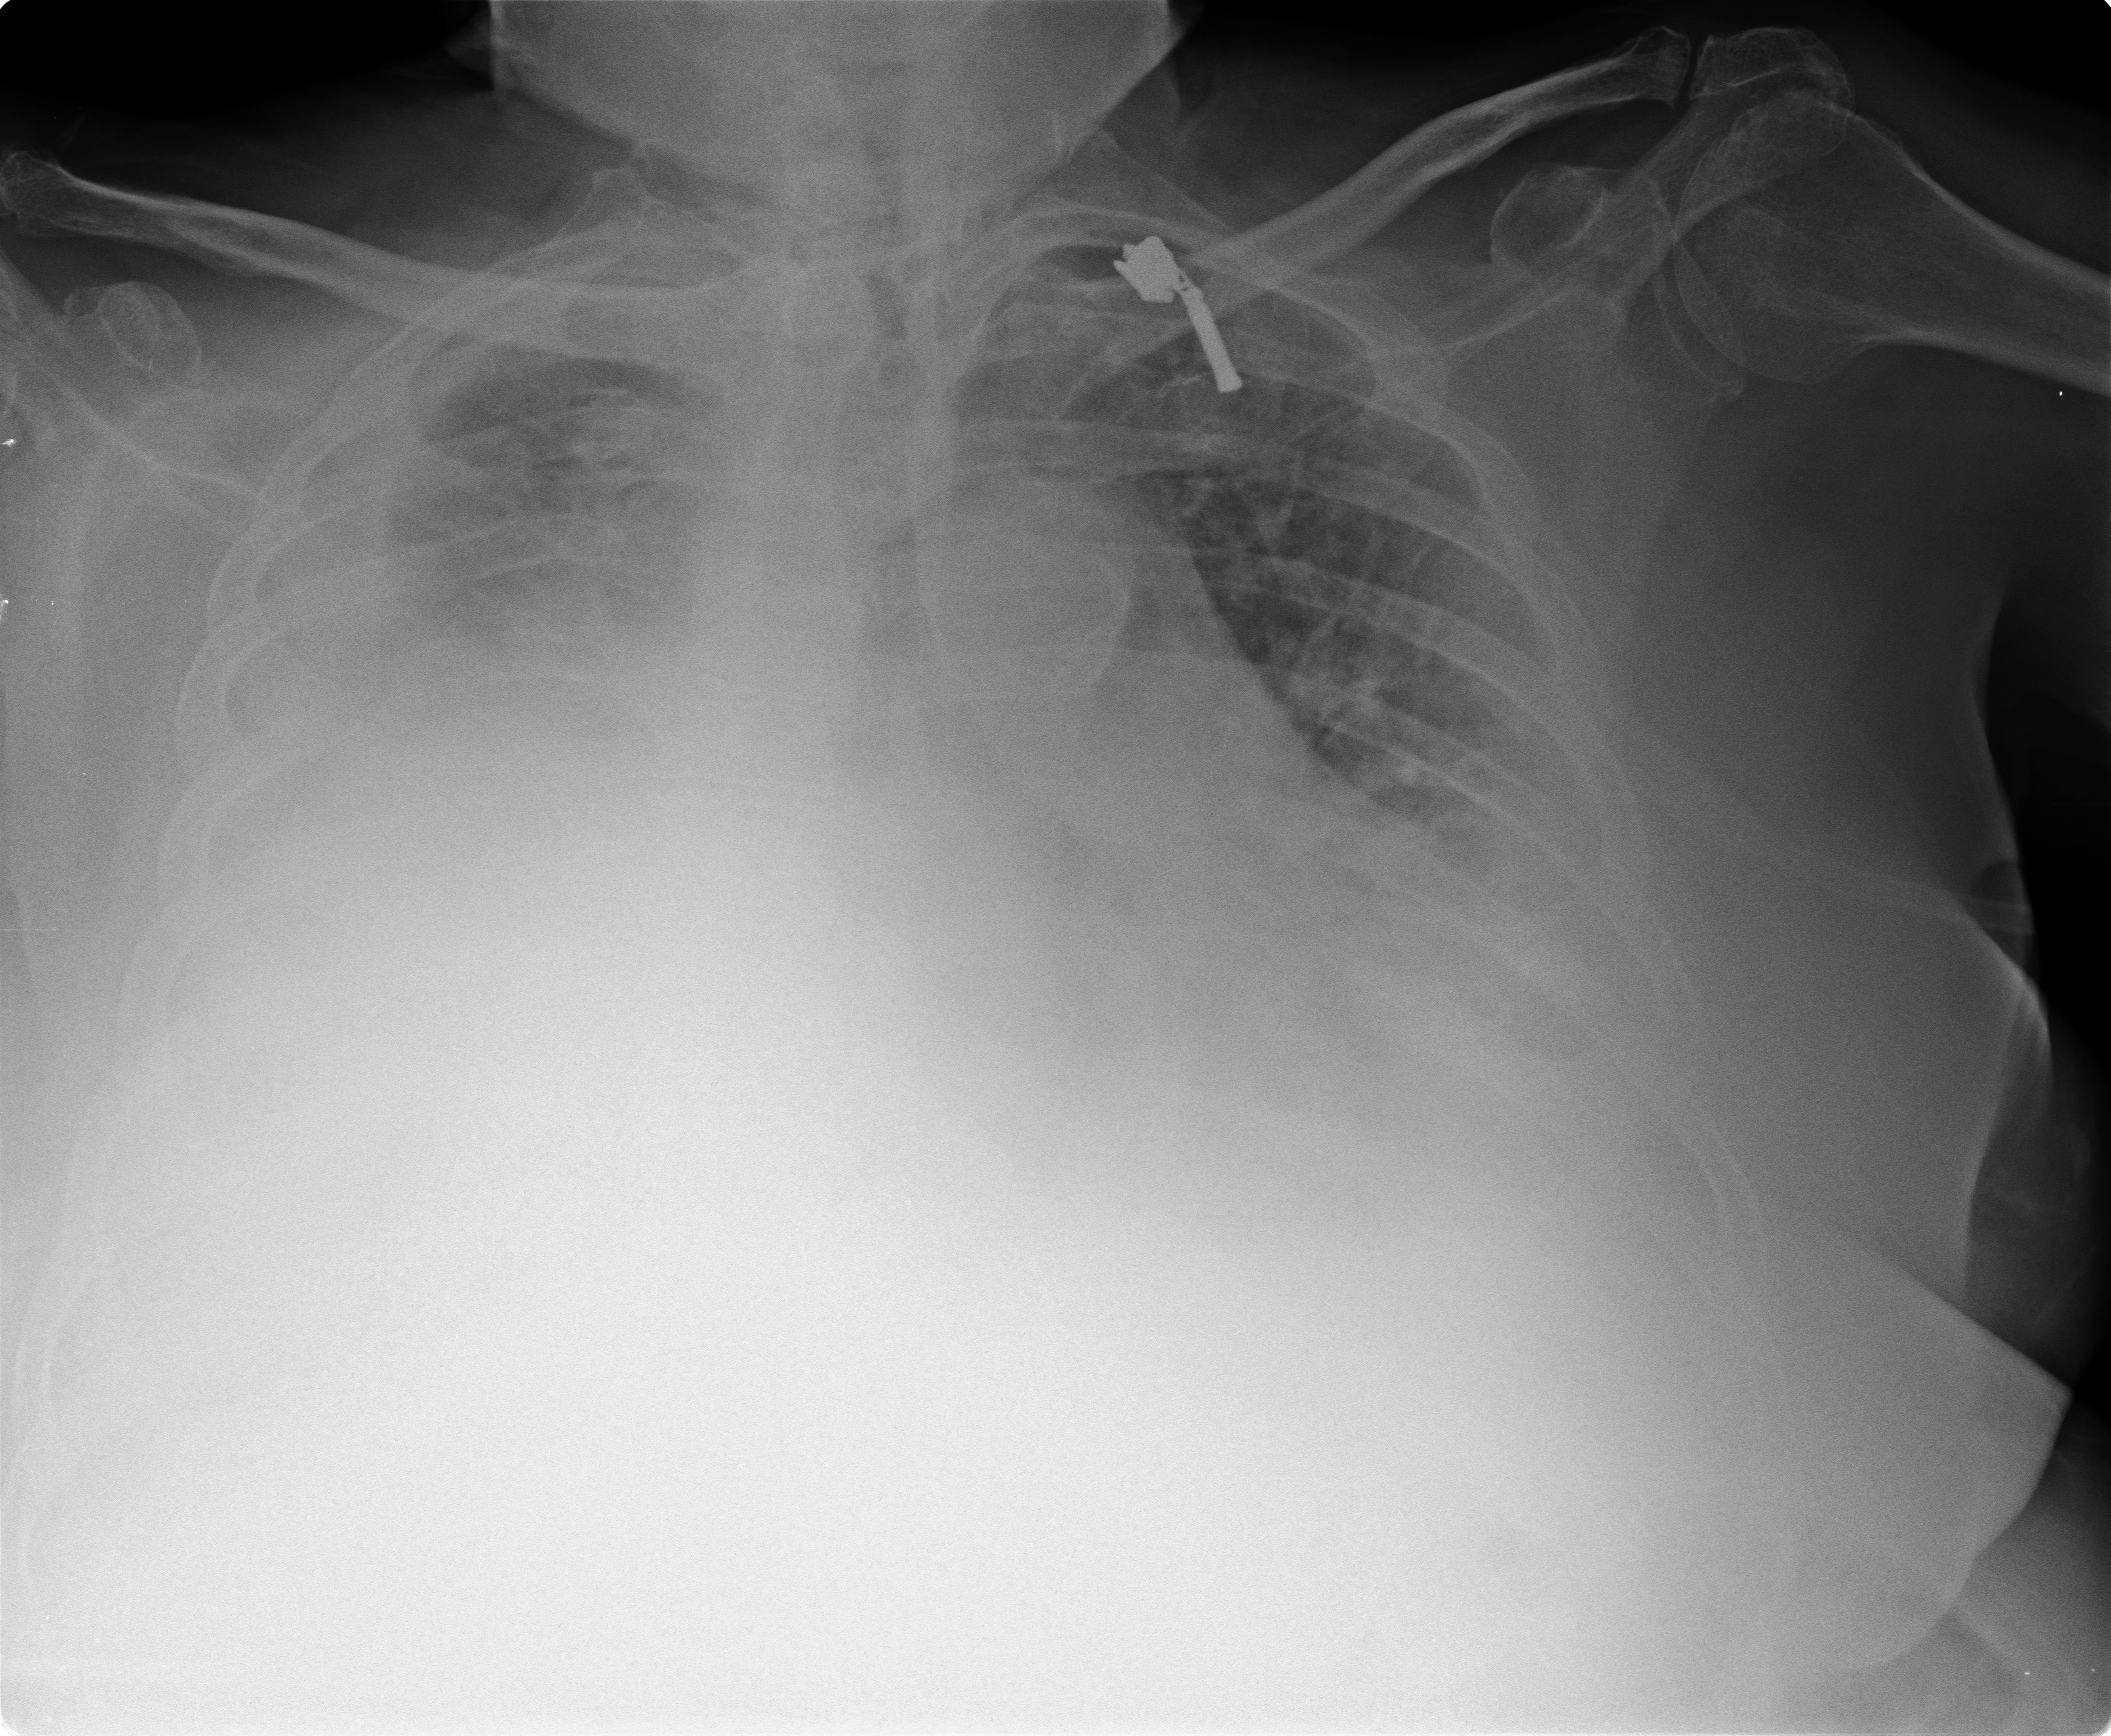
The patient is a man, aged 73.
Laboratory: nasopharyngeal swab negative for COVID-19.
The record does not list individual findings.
Examination: chest radiograph.
Radiologists classed the examination as showing a radiological finding.